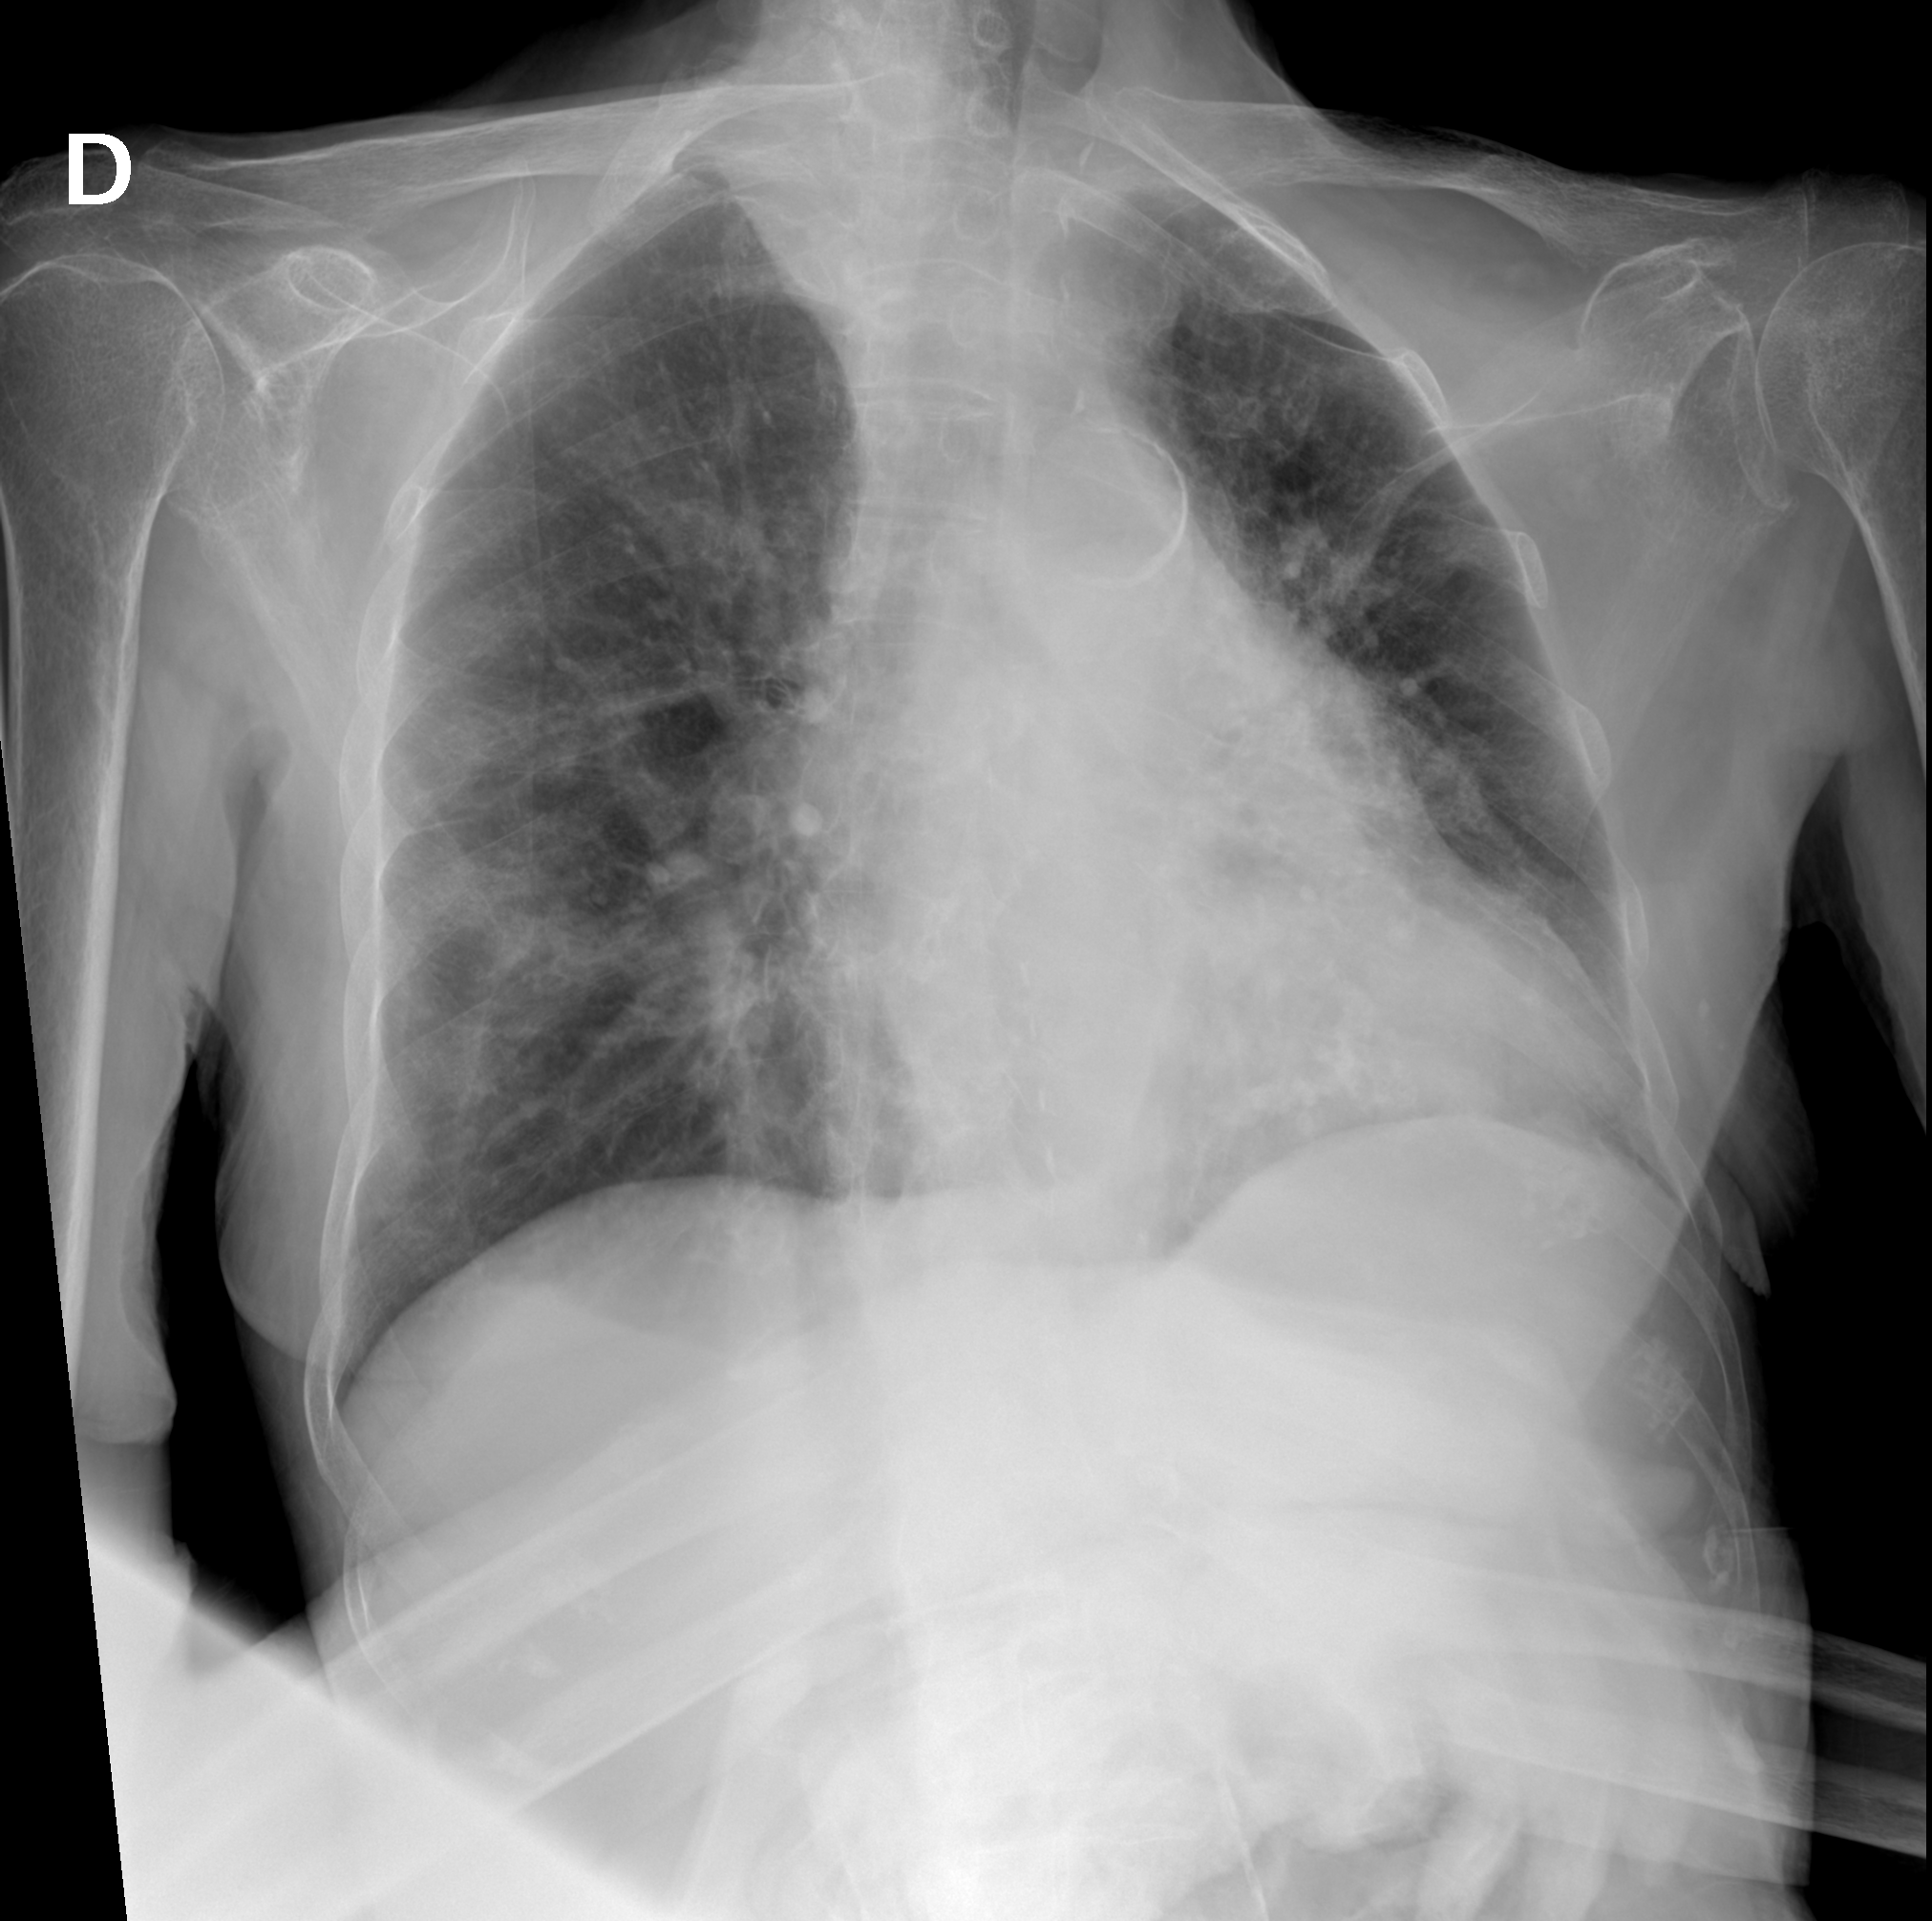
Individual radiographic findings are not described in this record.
Chest X-ray, AP projection.
LABORATORY (SARS-CoV-2, nasopharyngeal swab):
Positive.